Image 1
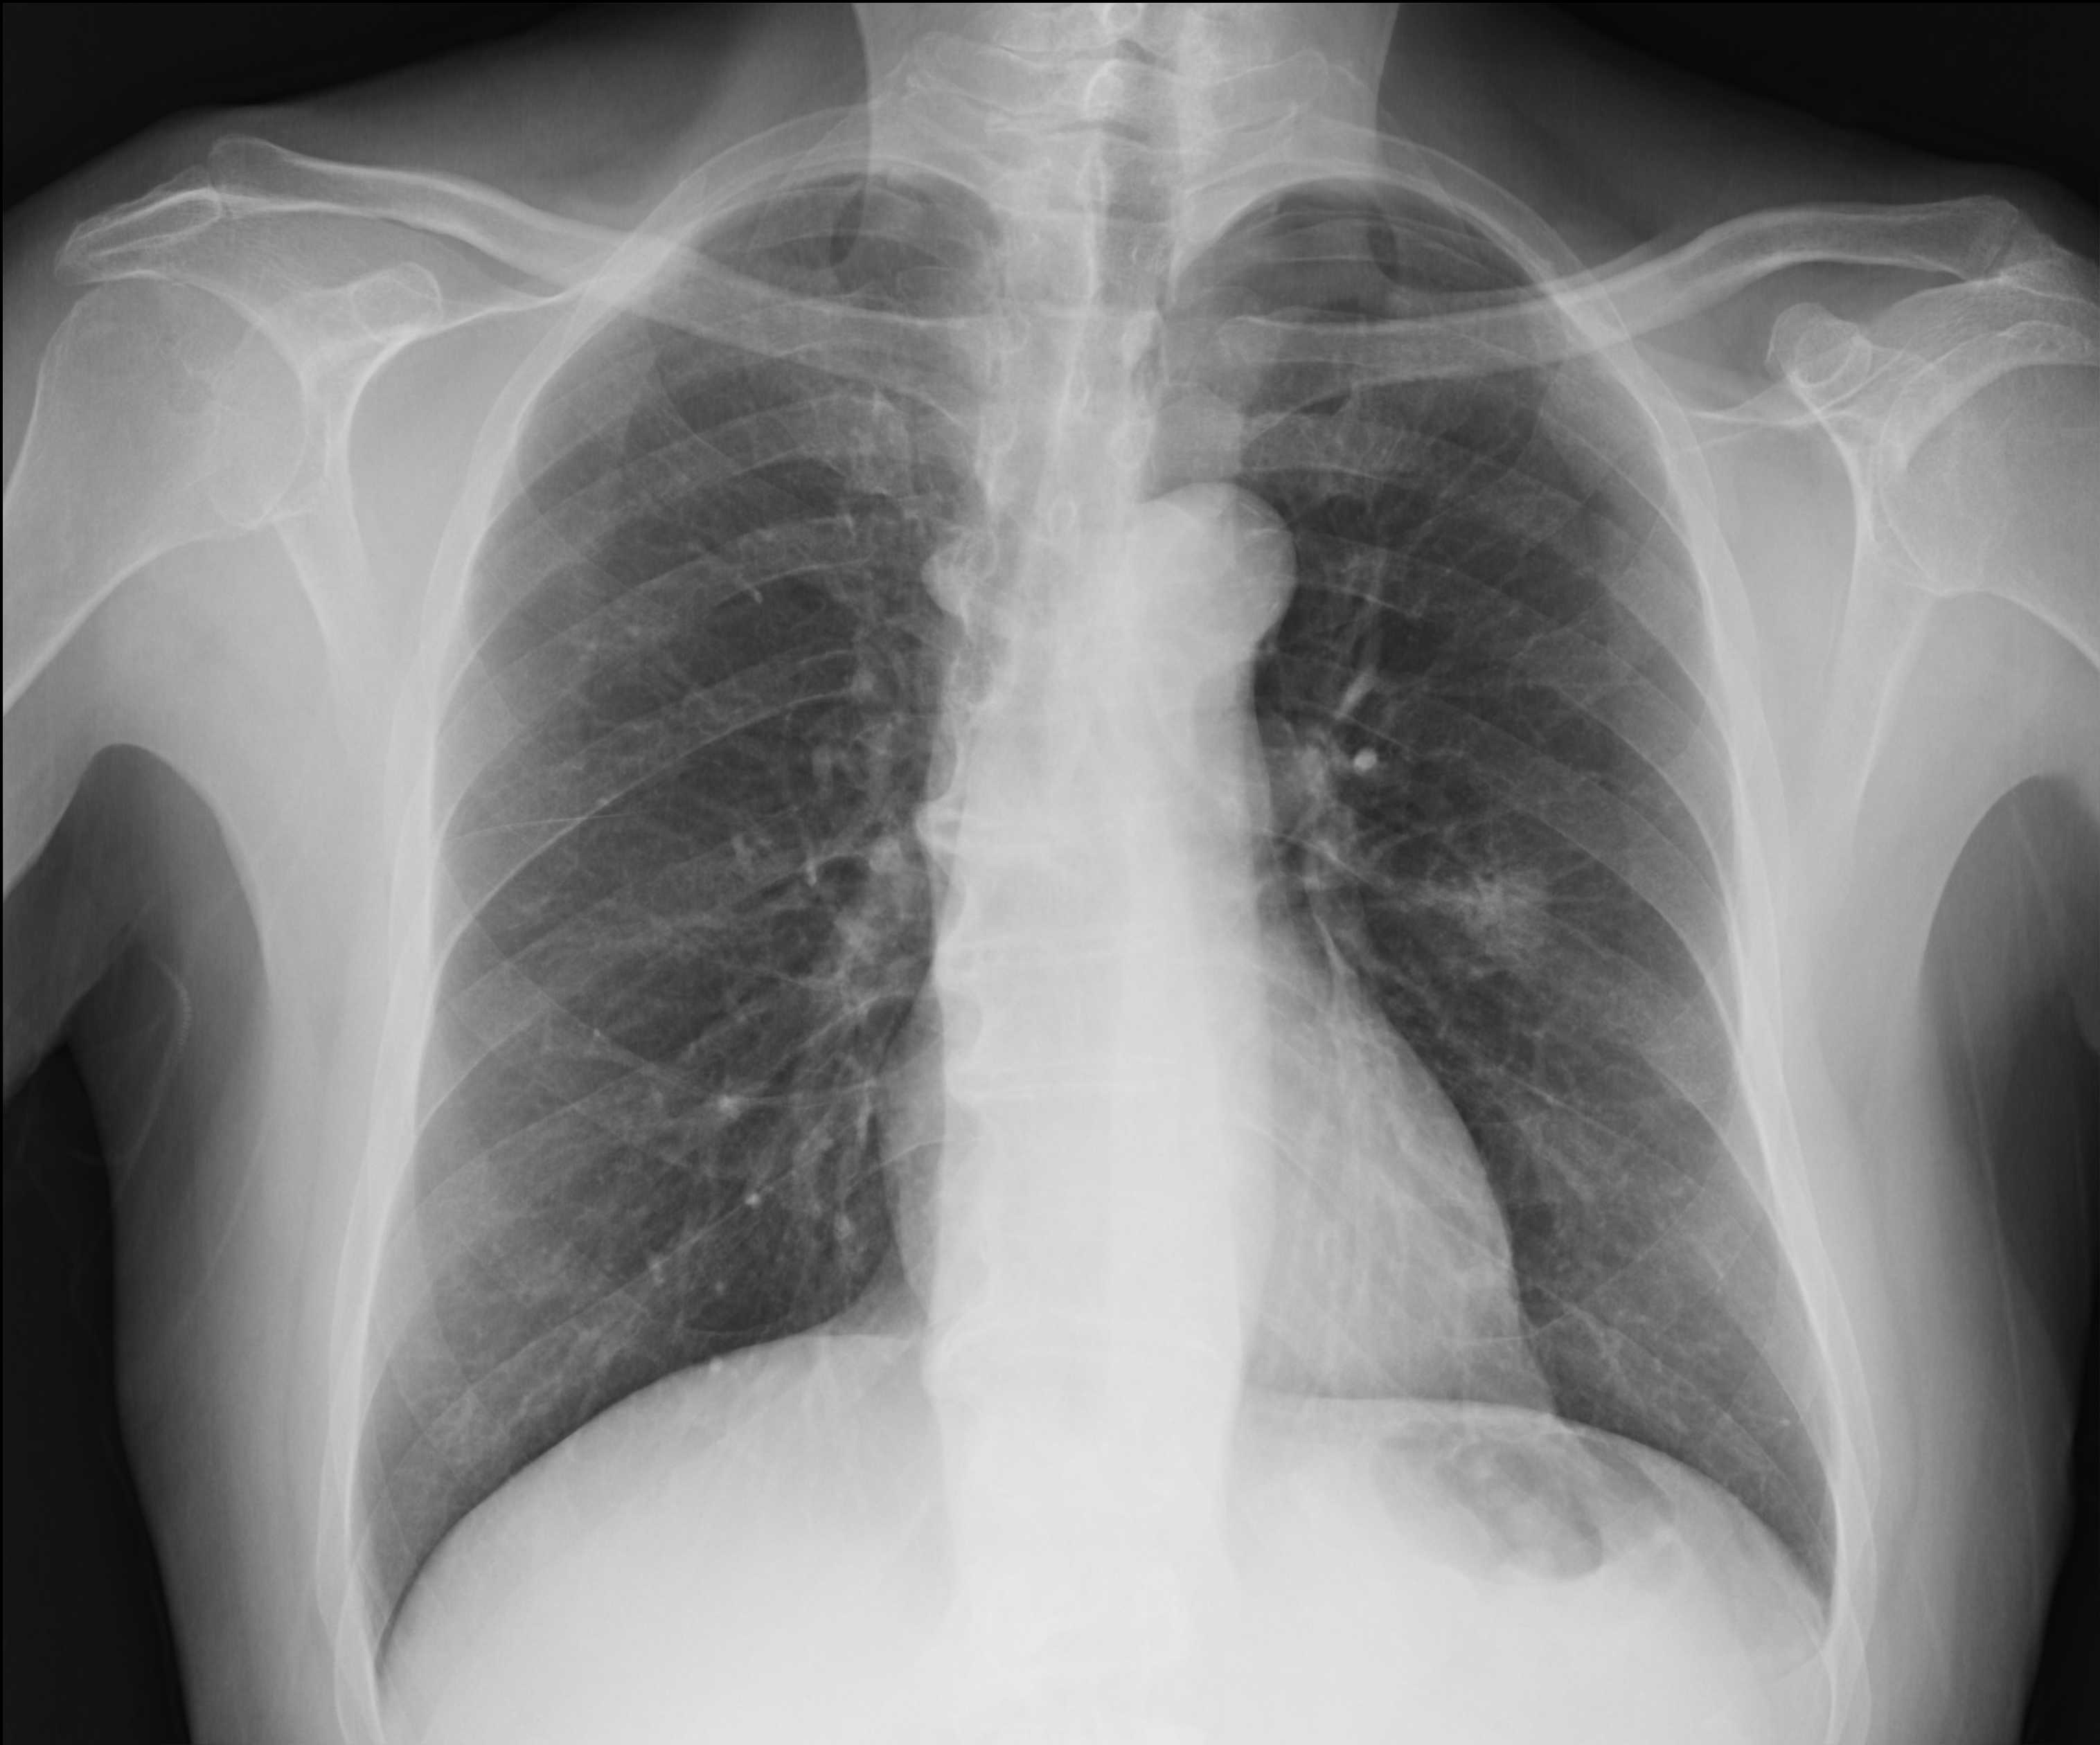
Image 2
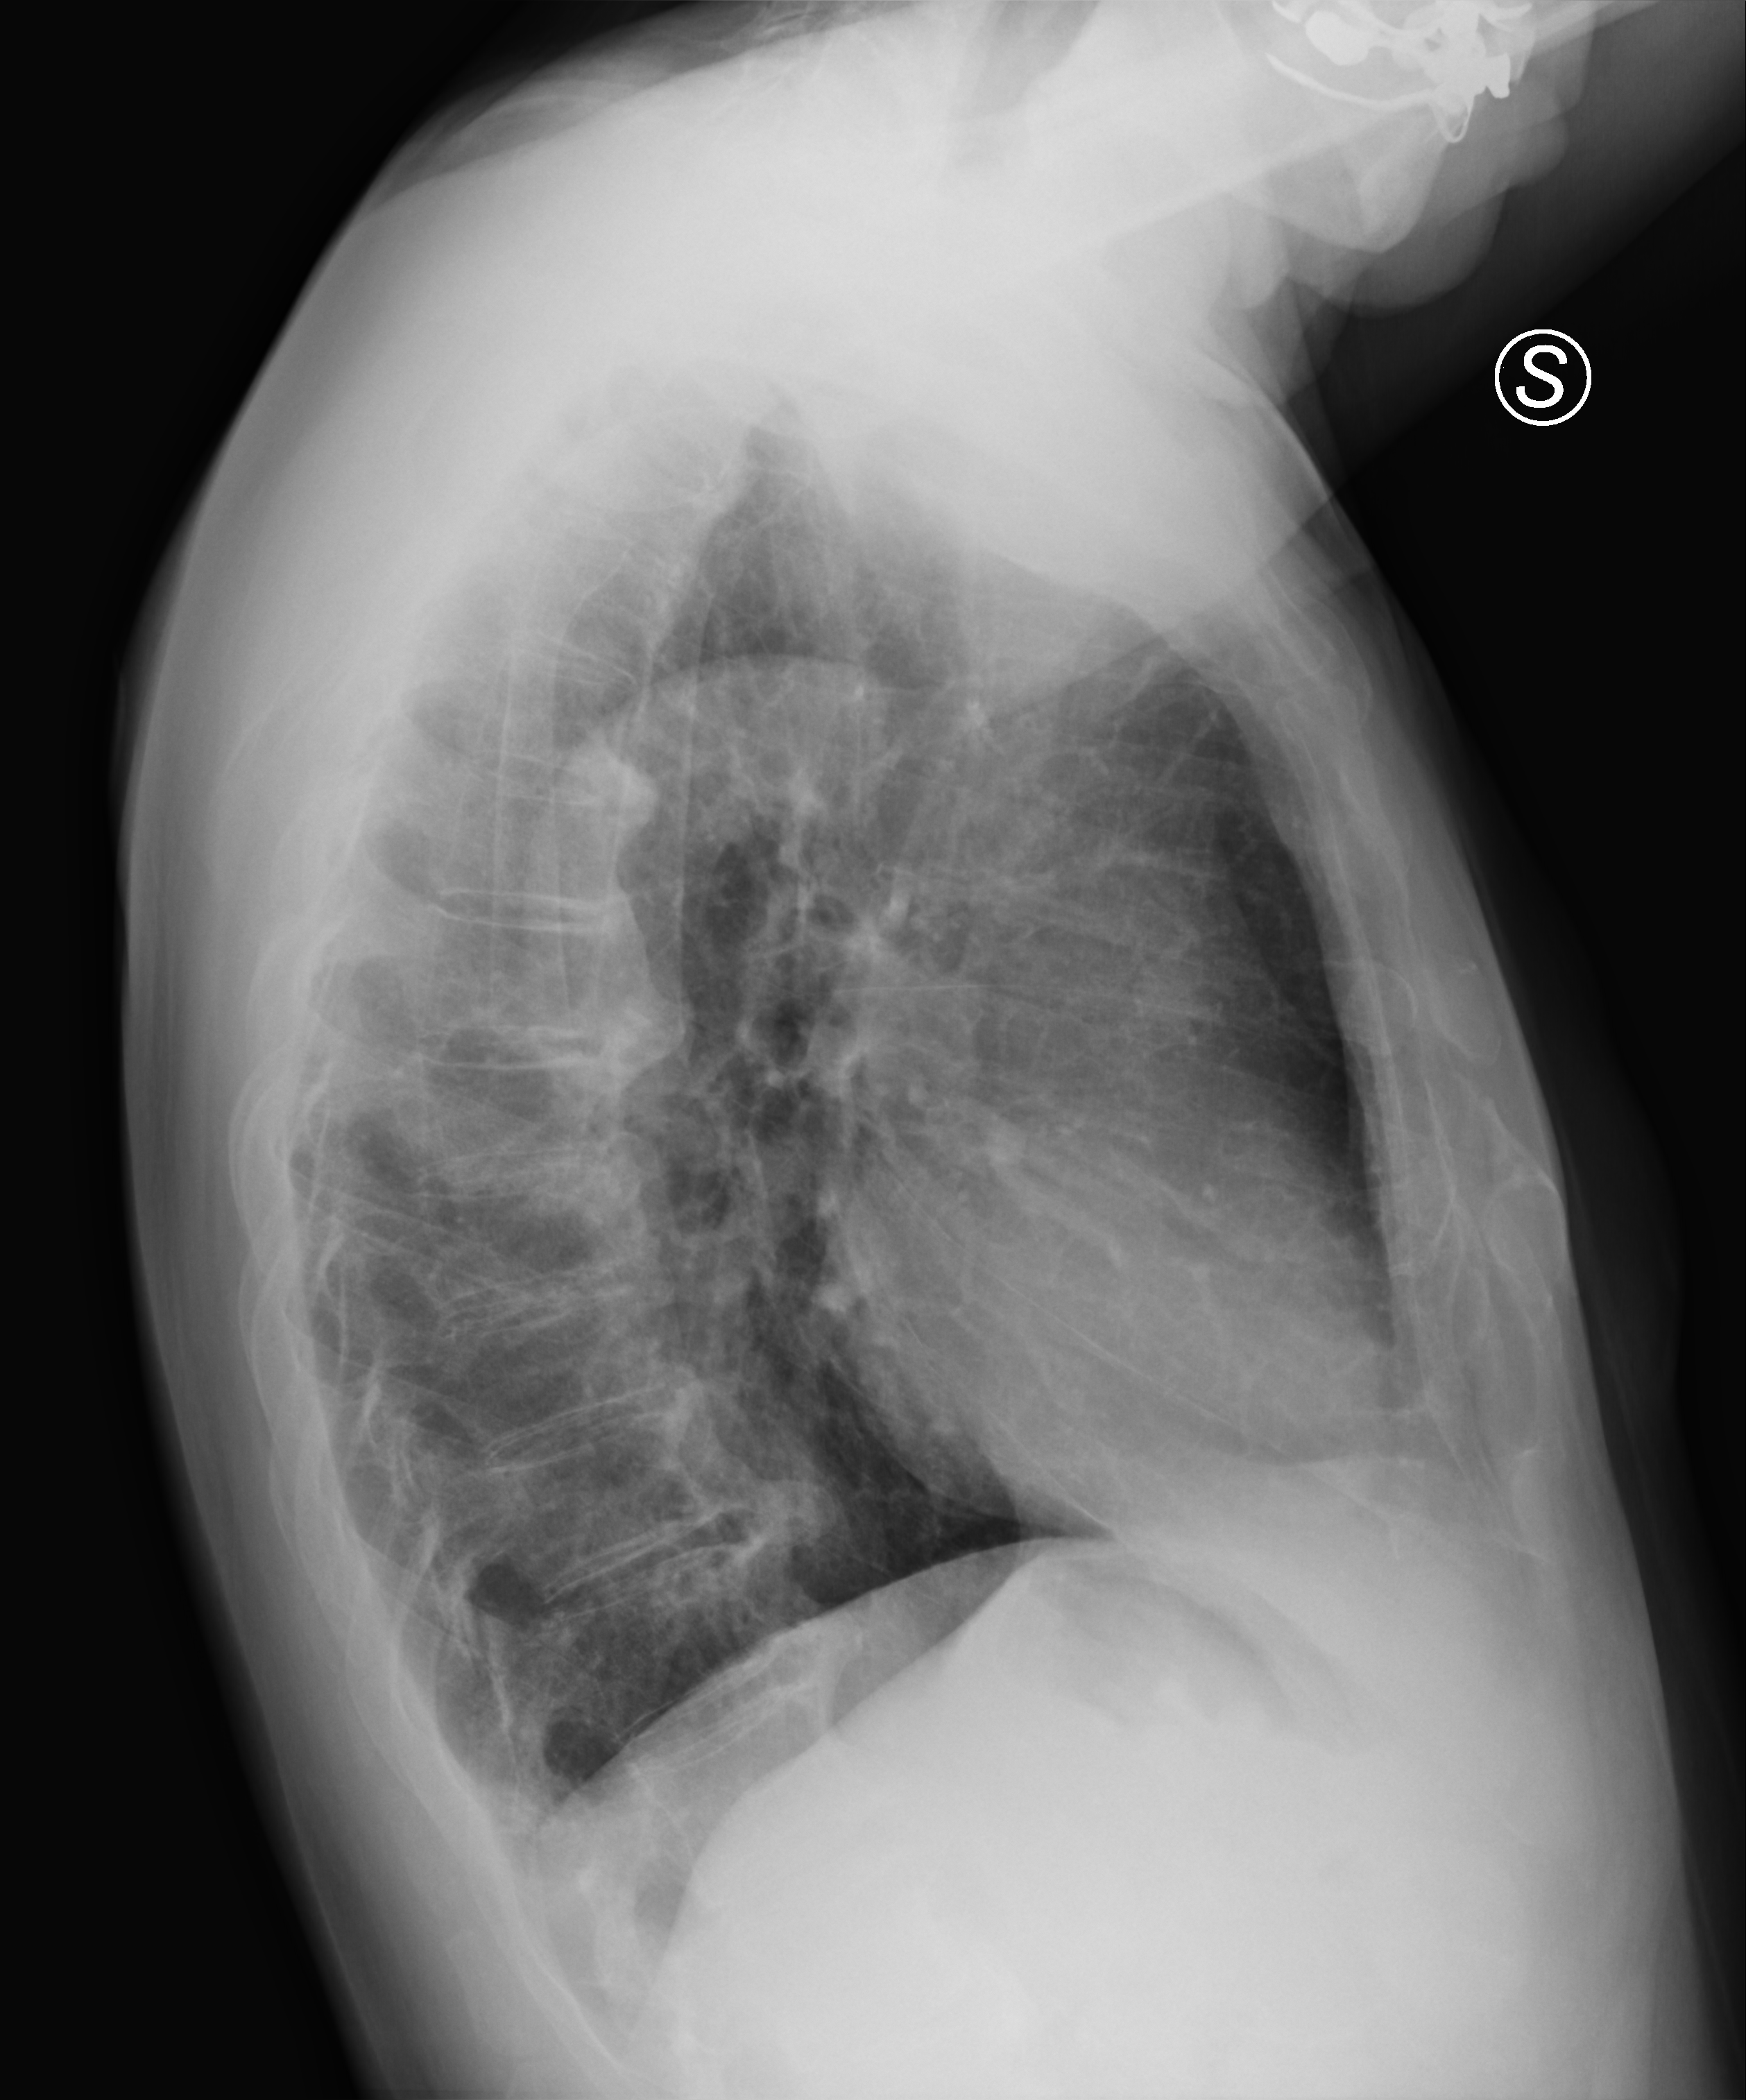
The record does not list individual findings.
Chest radiographs from one examination: PA (Image 1), lateral (Image 2).
Laboratory testing of a nasopharyngeal swab was negative for SARS-CoV-2.
The examination was labelled abnormal.